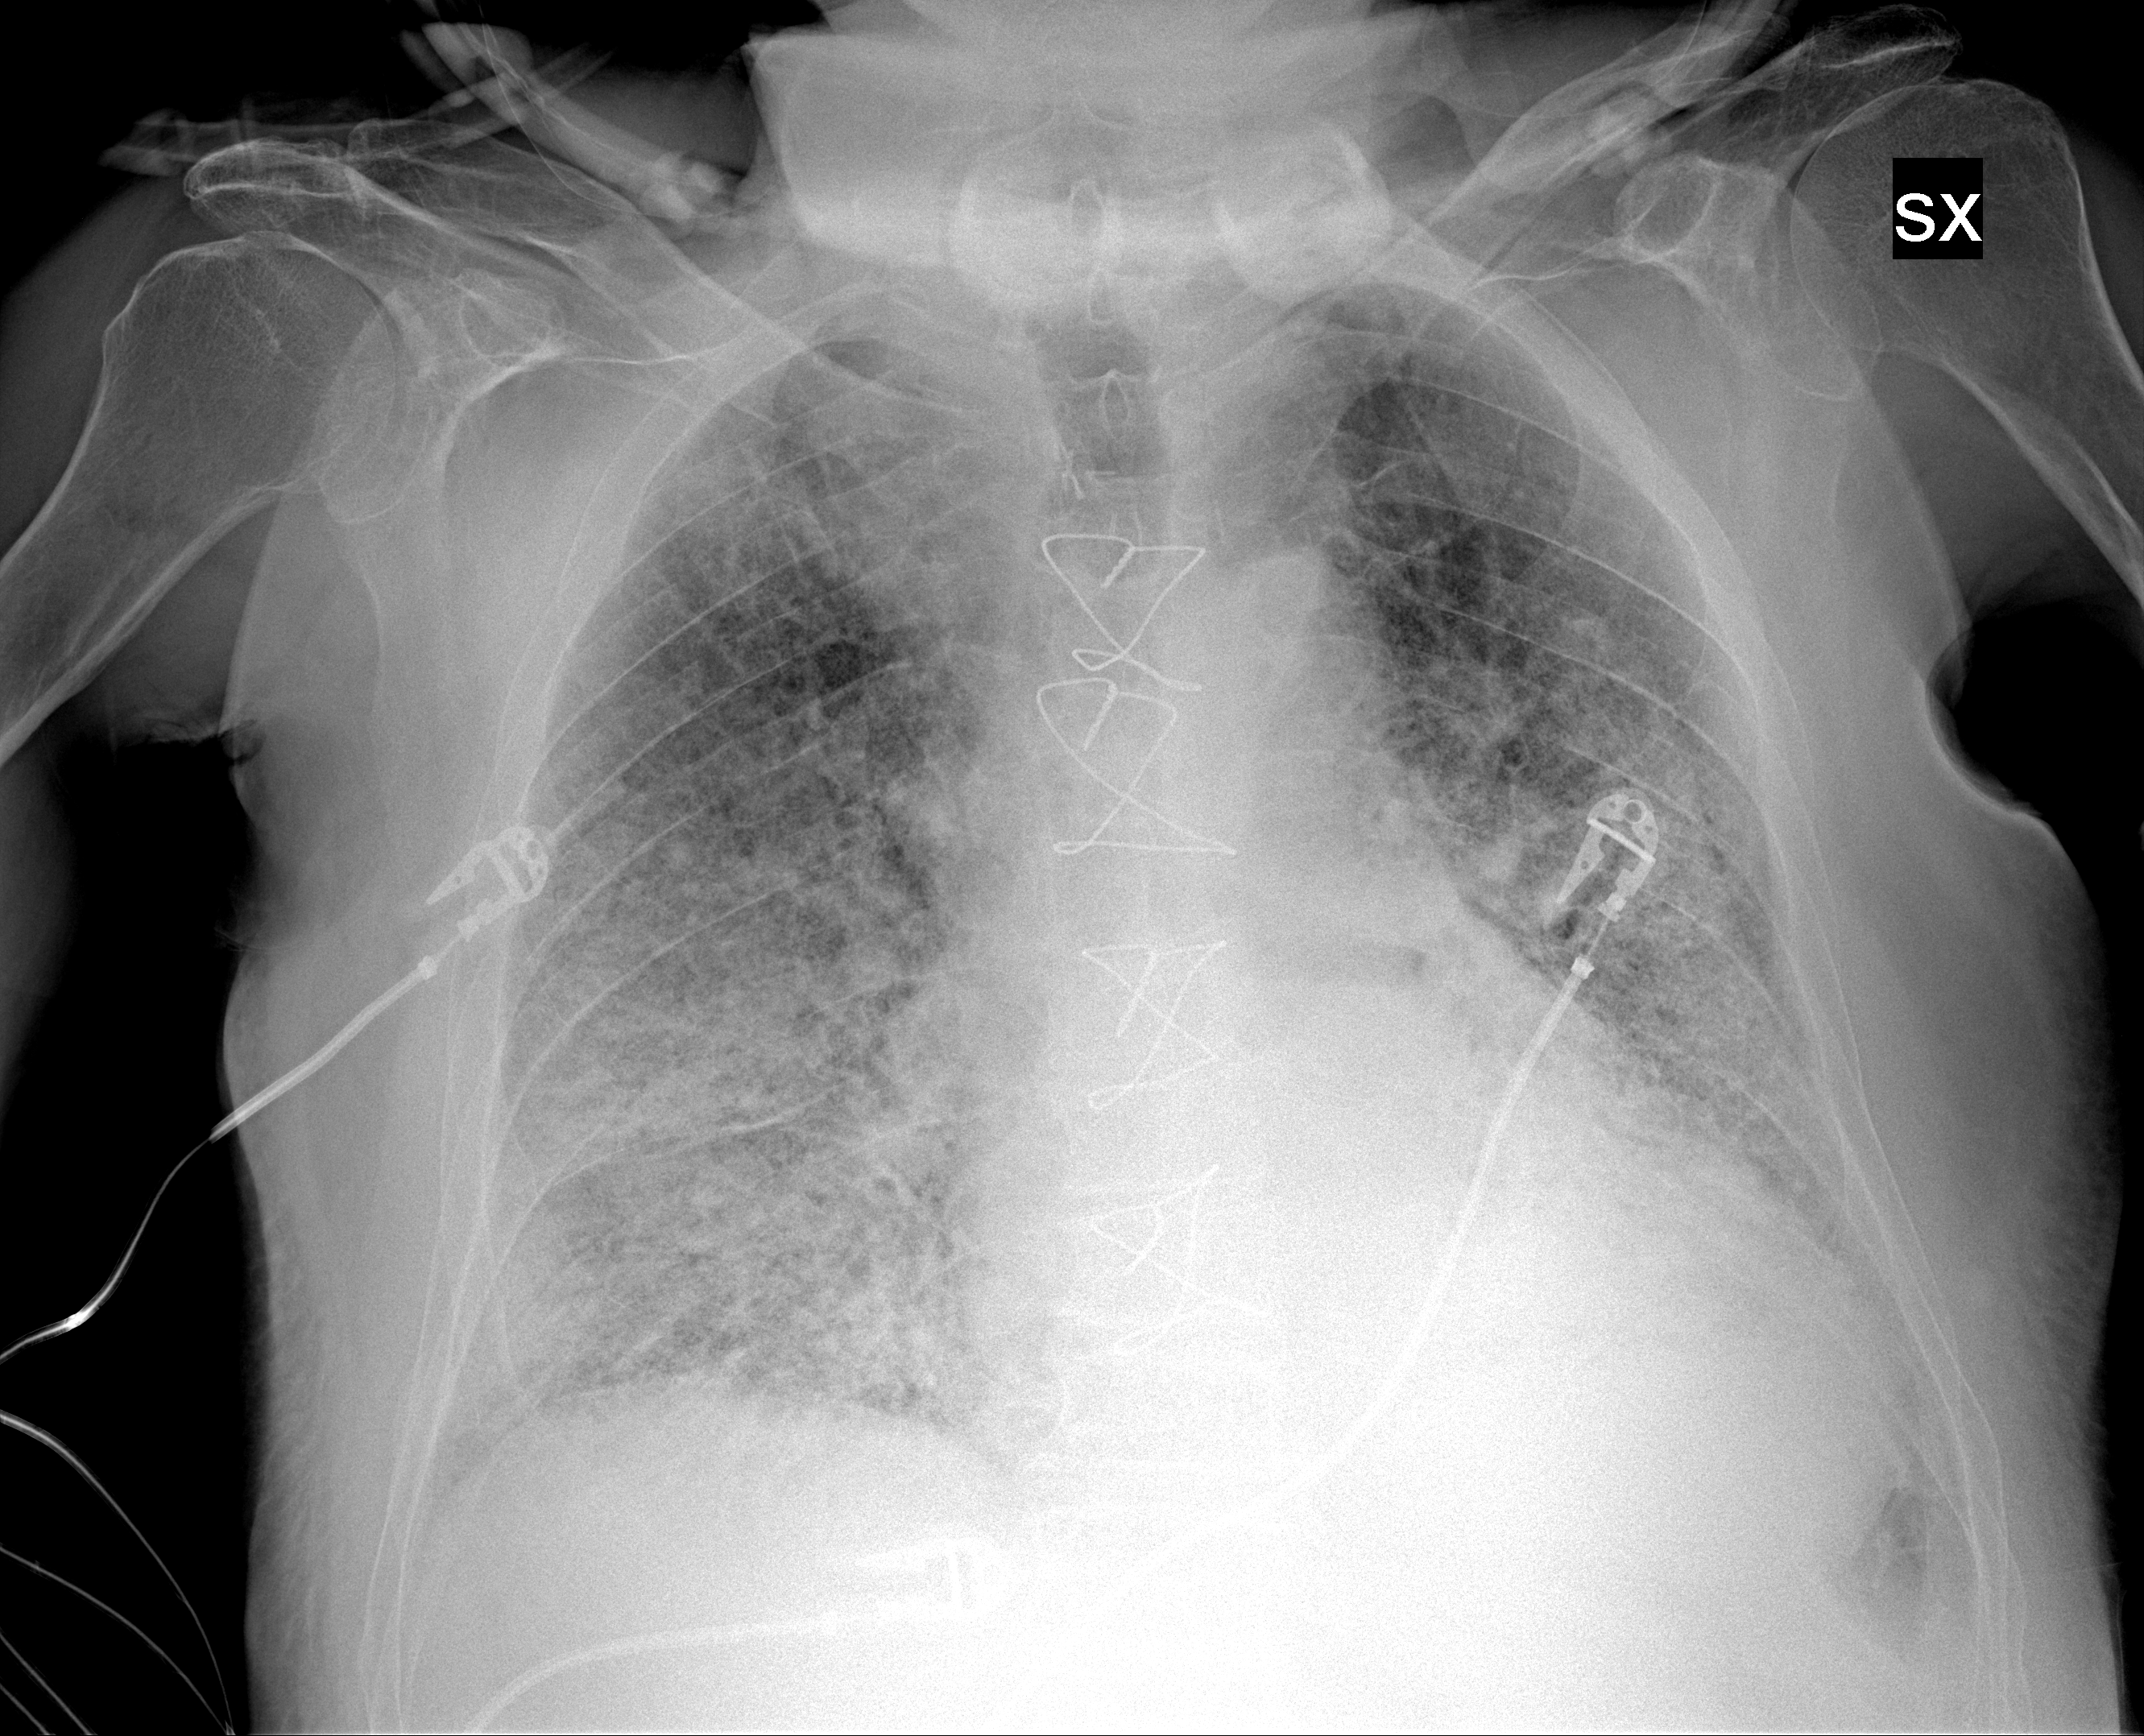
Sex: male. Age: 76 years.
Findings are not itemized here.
Chest X-ray, anteroposterior (AP) projection.
Radiologists classed the examination as showing a radiological finding.
A nasopharyngeal swab confirmed SARS-CoV-2 infection in this patient.